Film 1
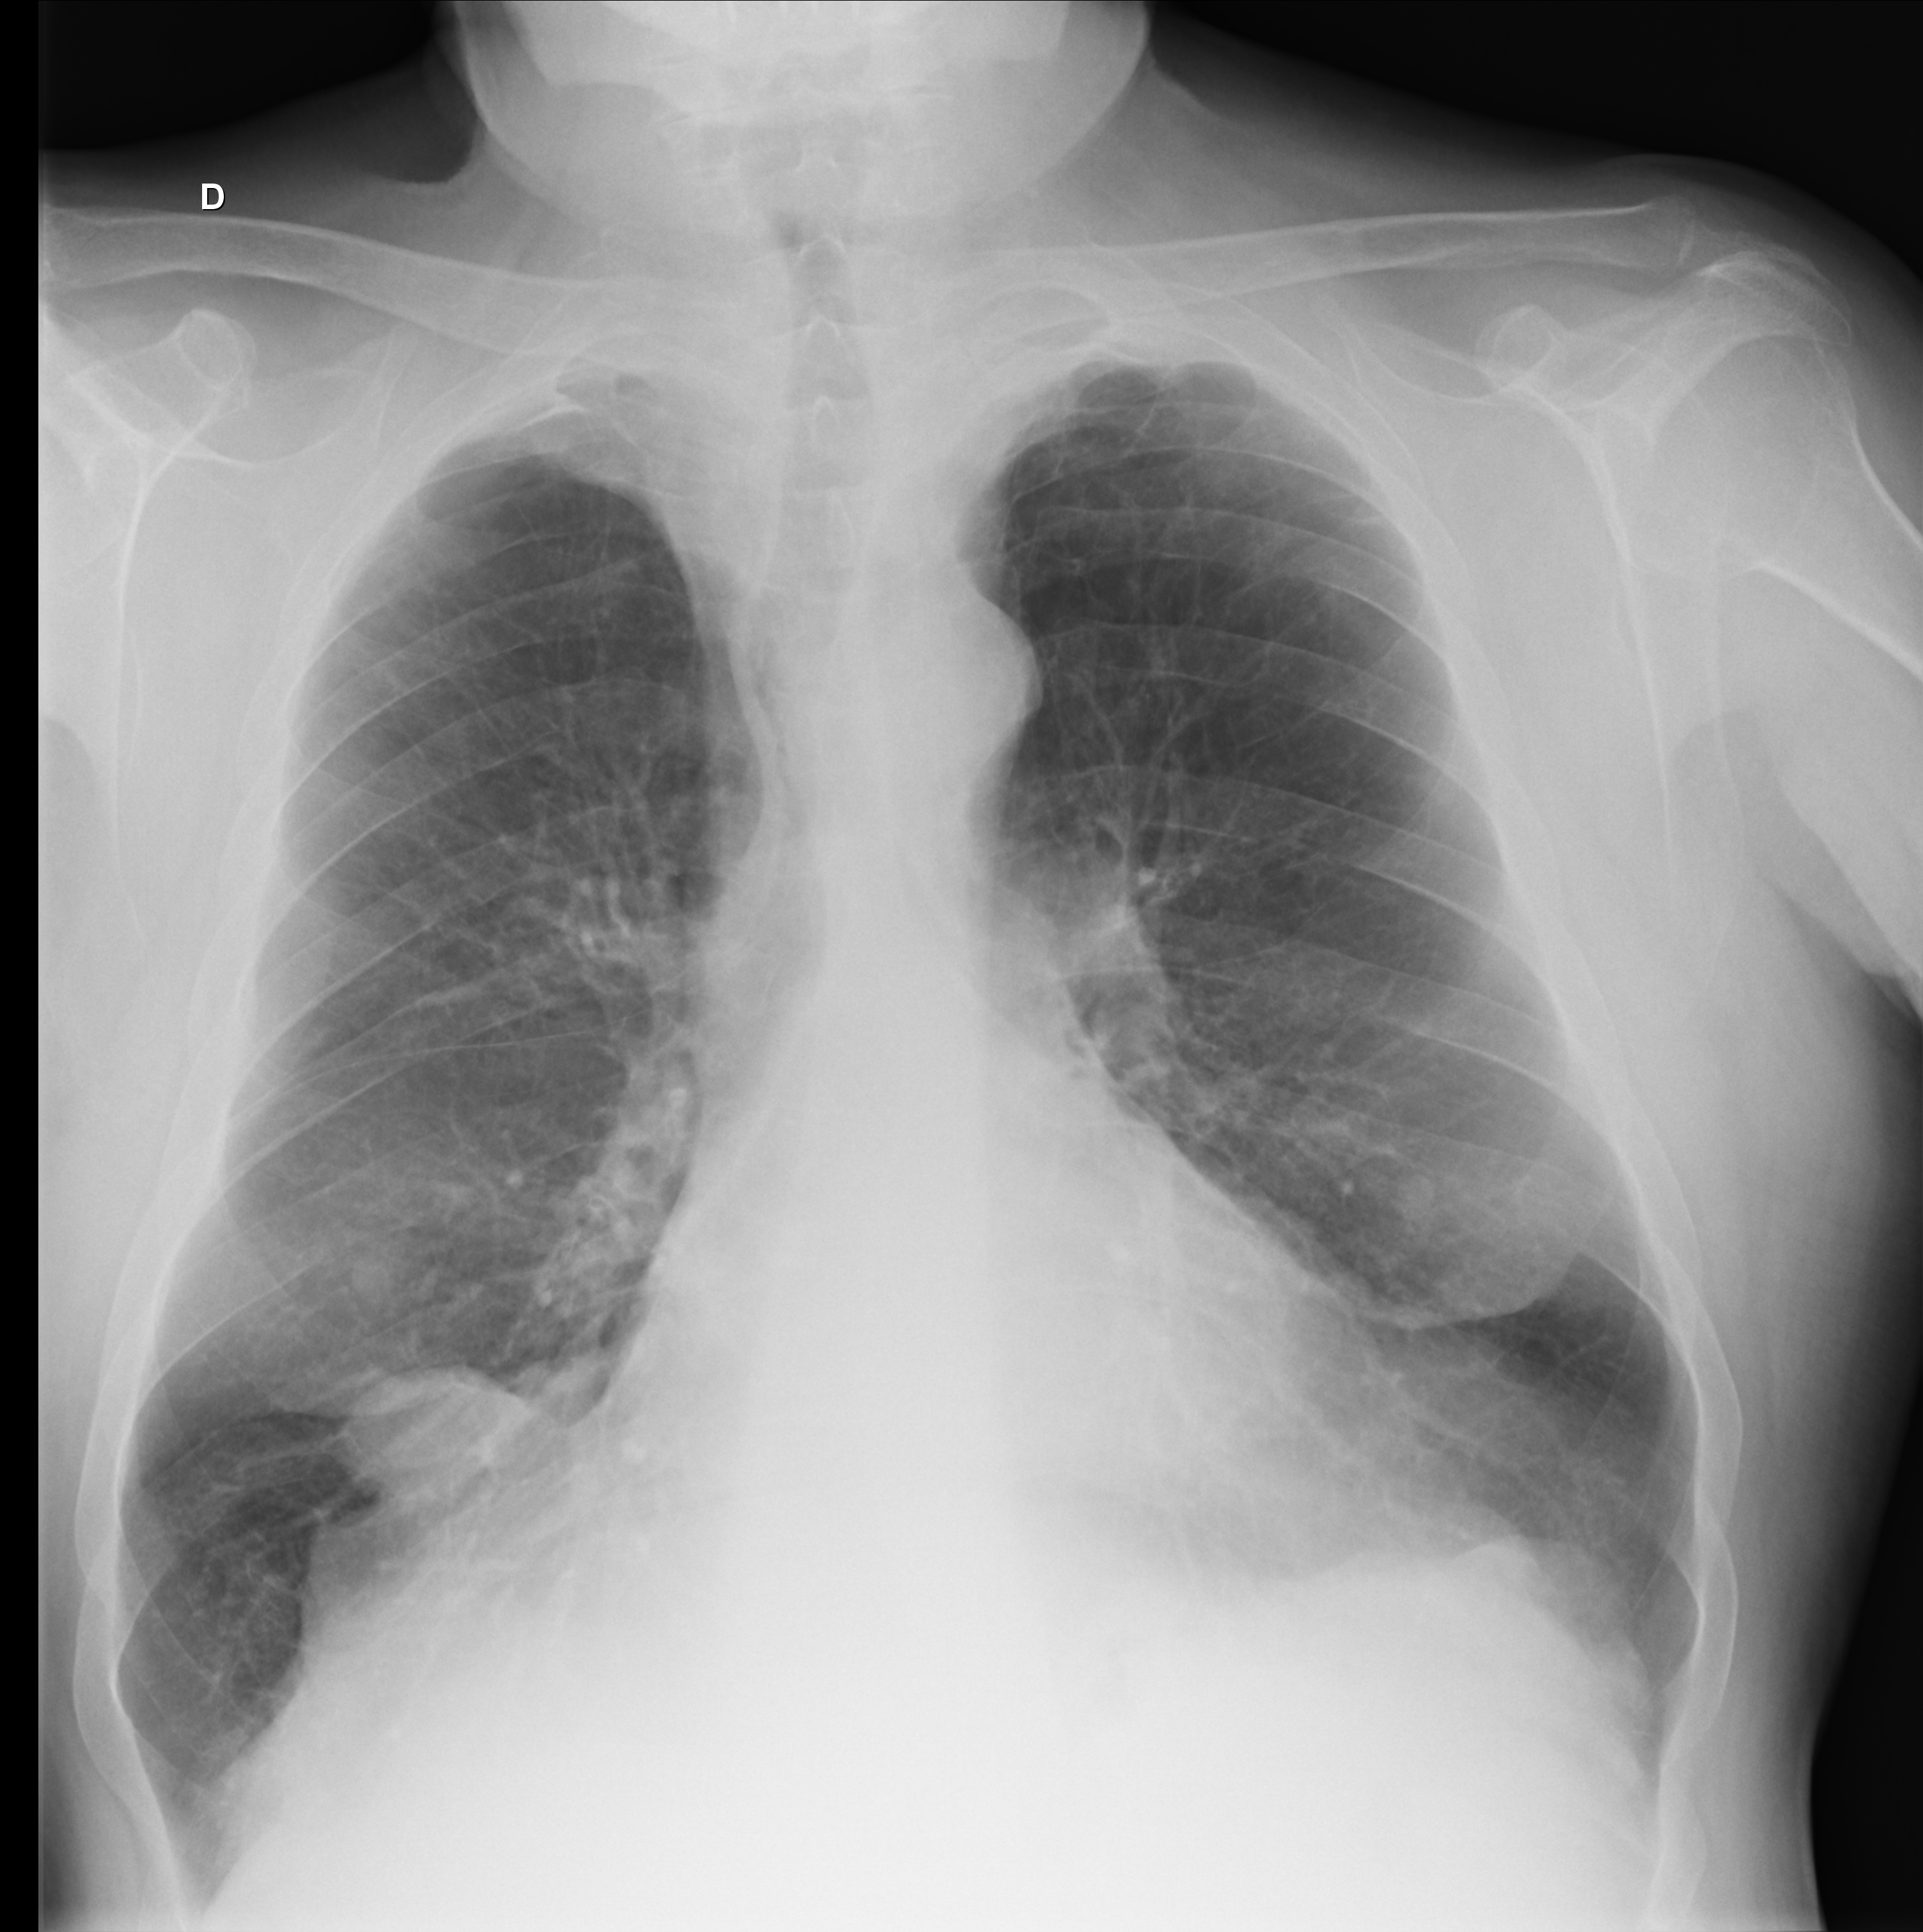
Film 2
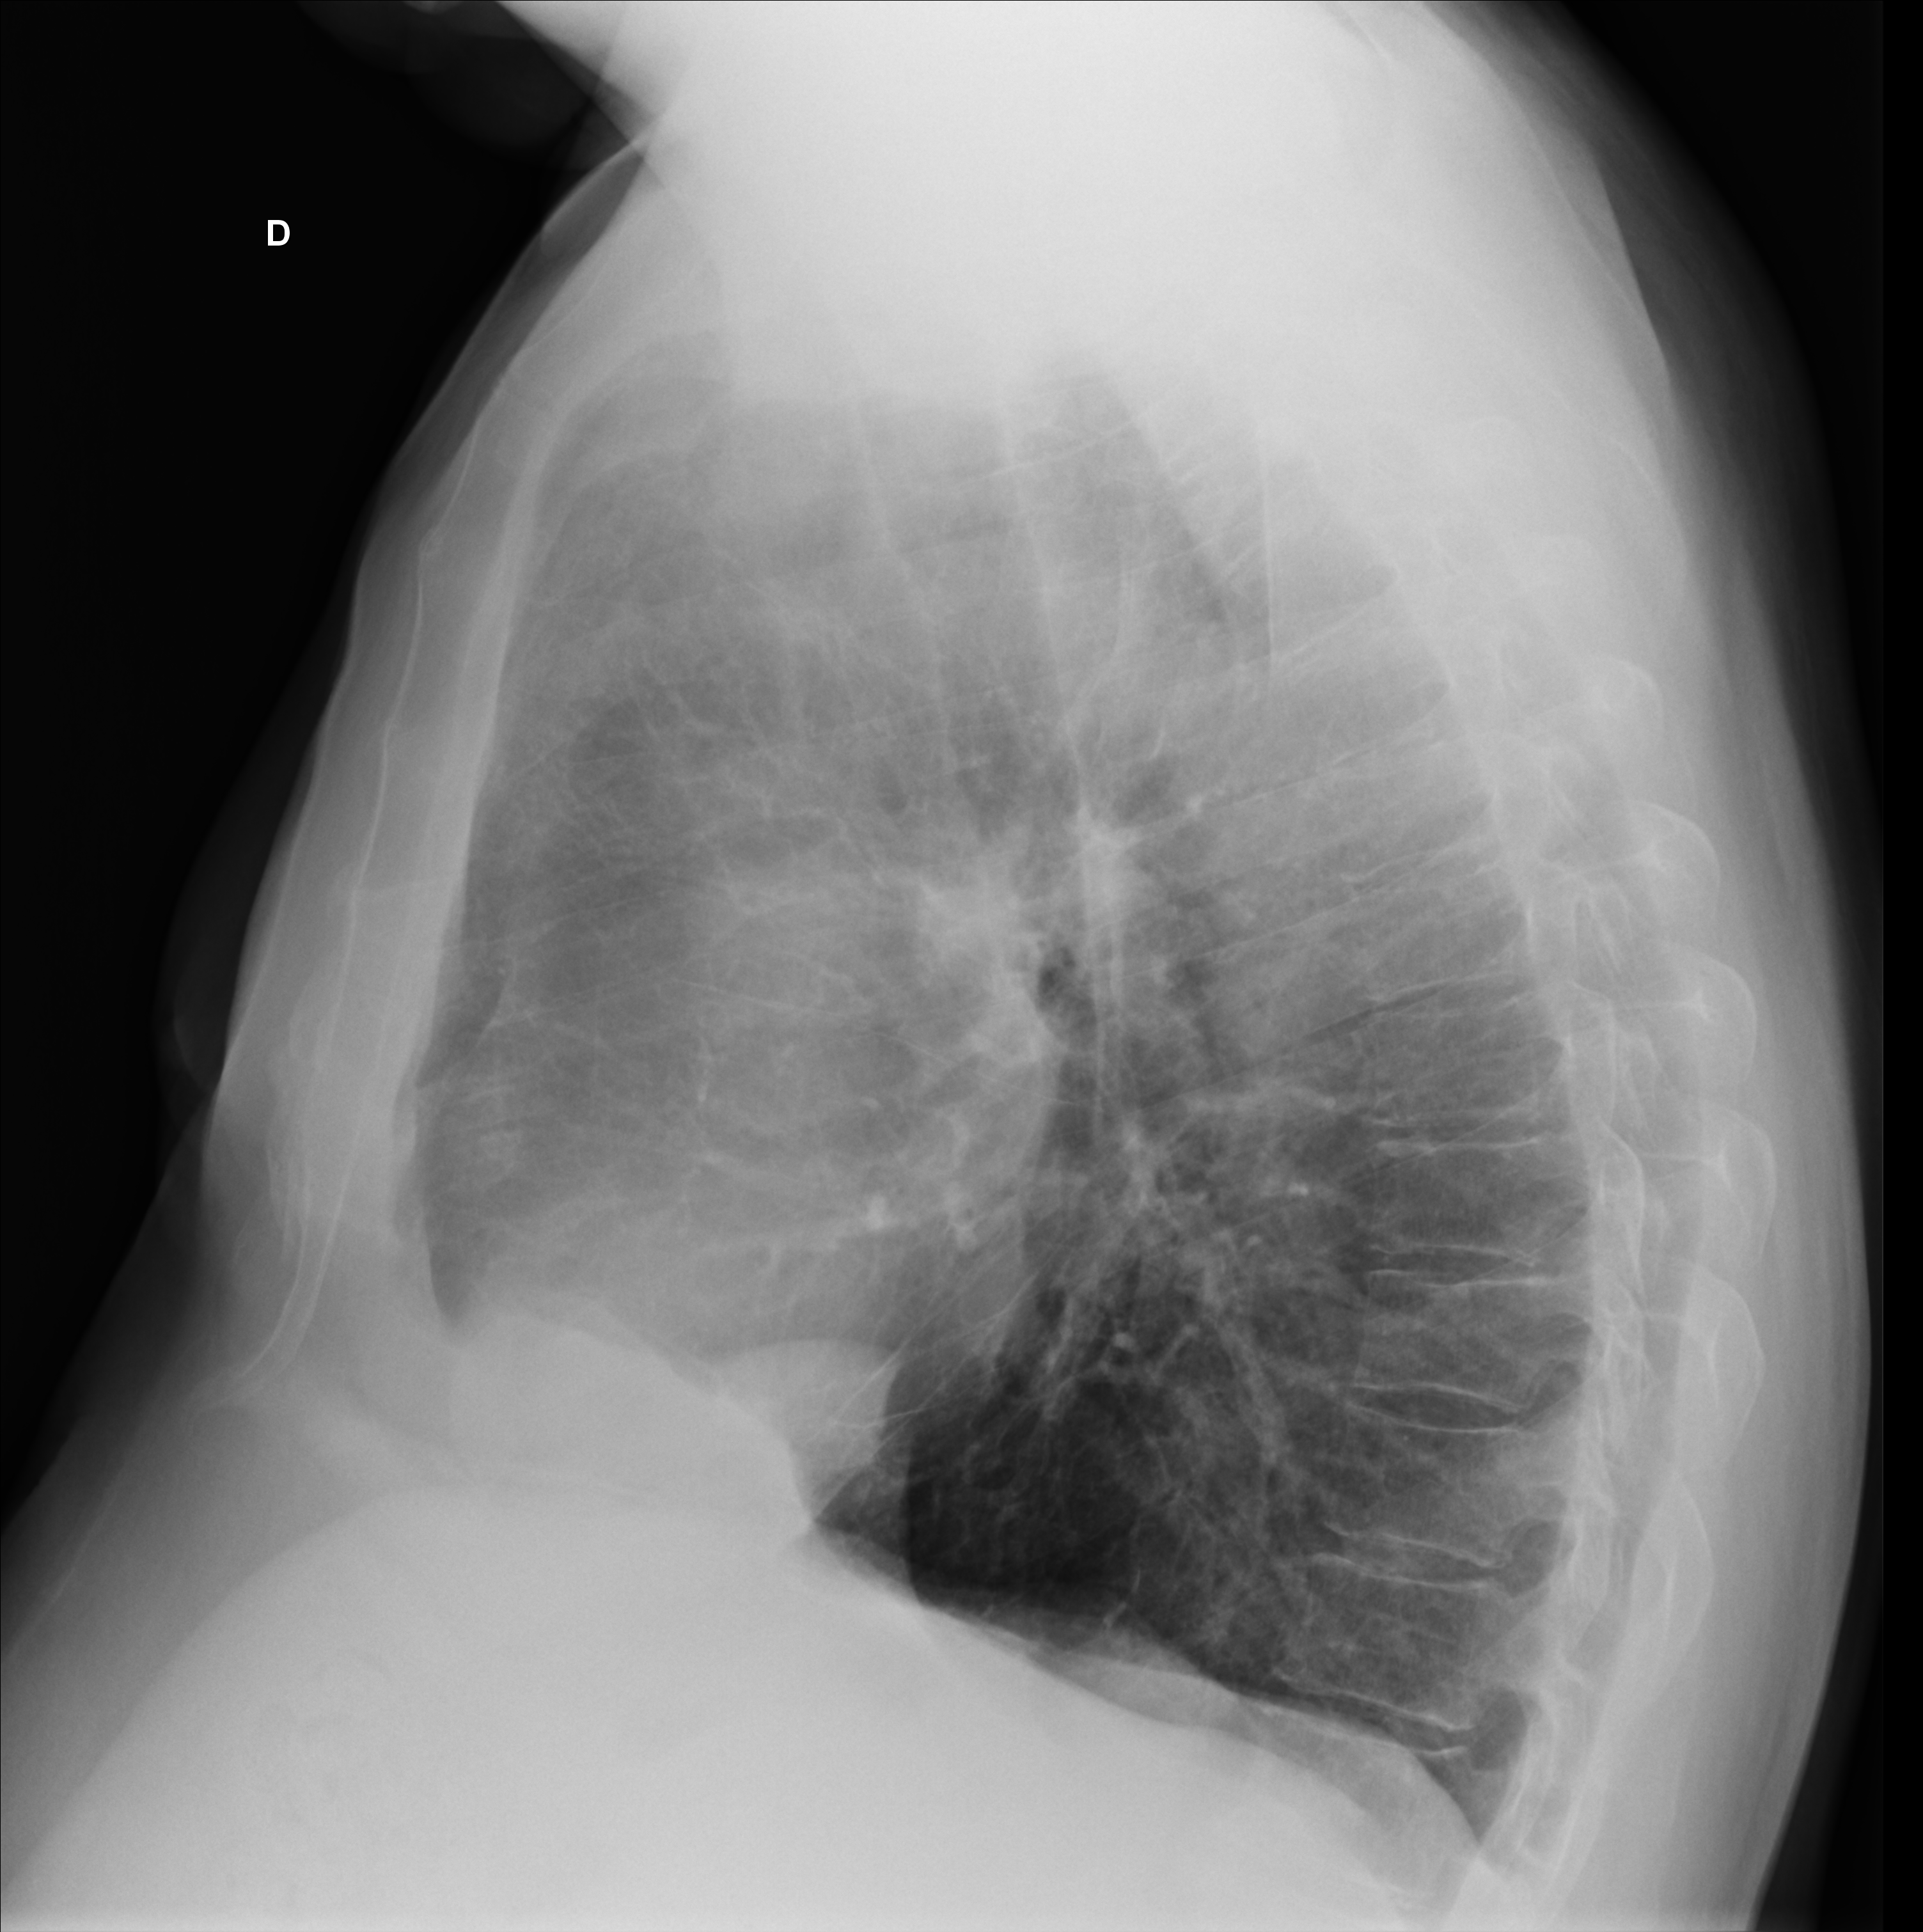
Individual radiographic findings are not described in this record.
Examination: chest radiograph
Projection: PA (Film 1), lateral (Film 2)
COVID-19 swab: negative
Recorded assessment: abnormal finding present